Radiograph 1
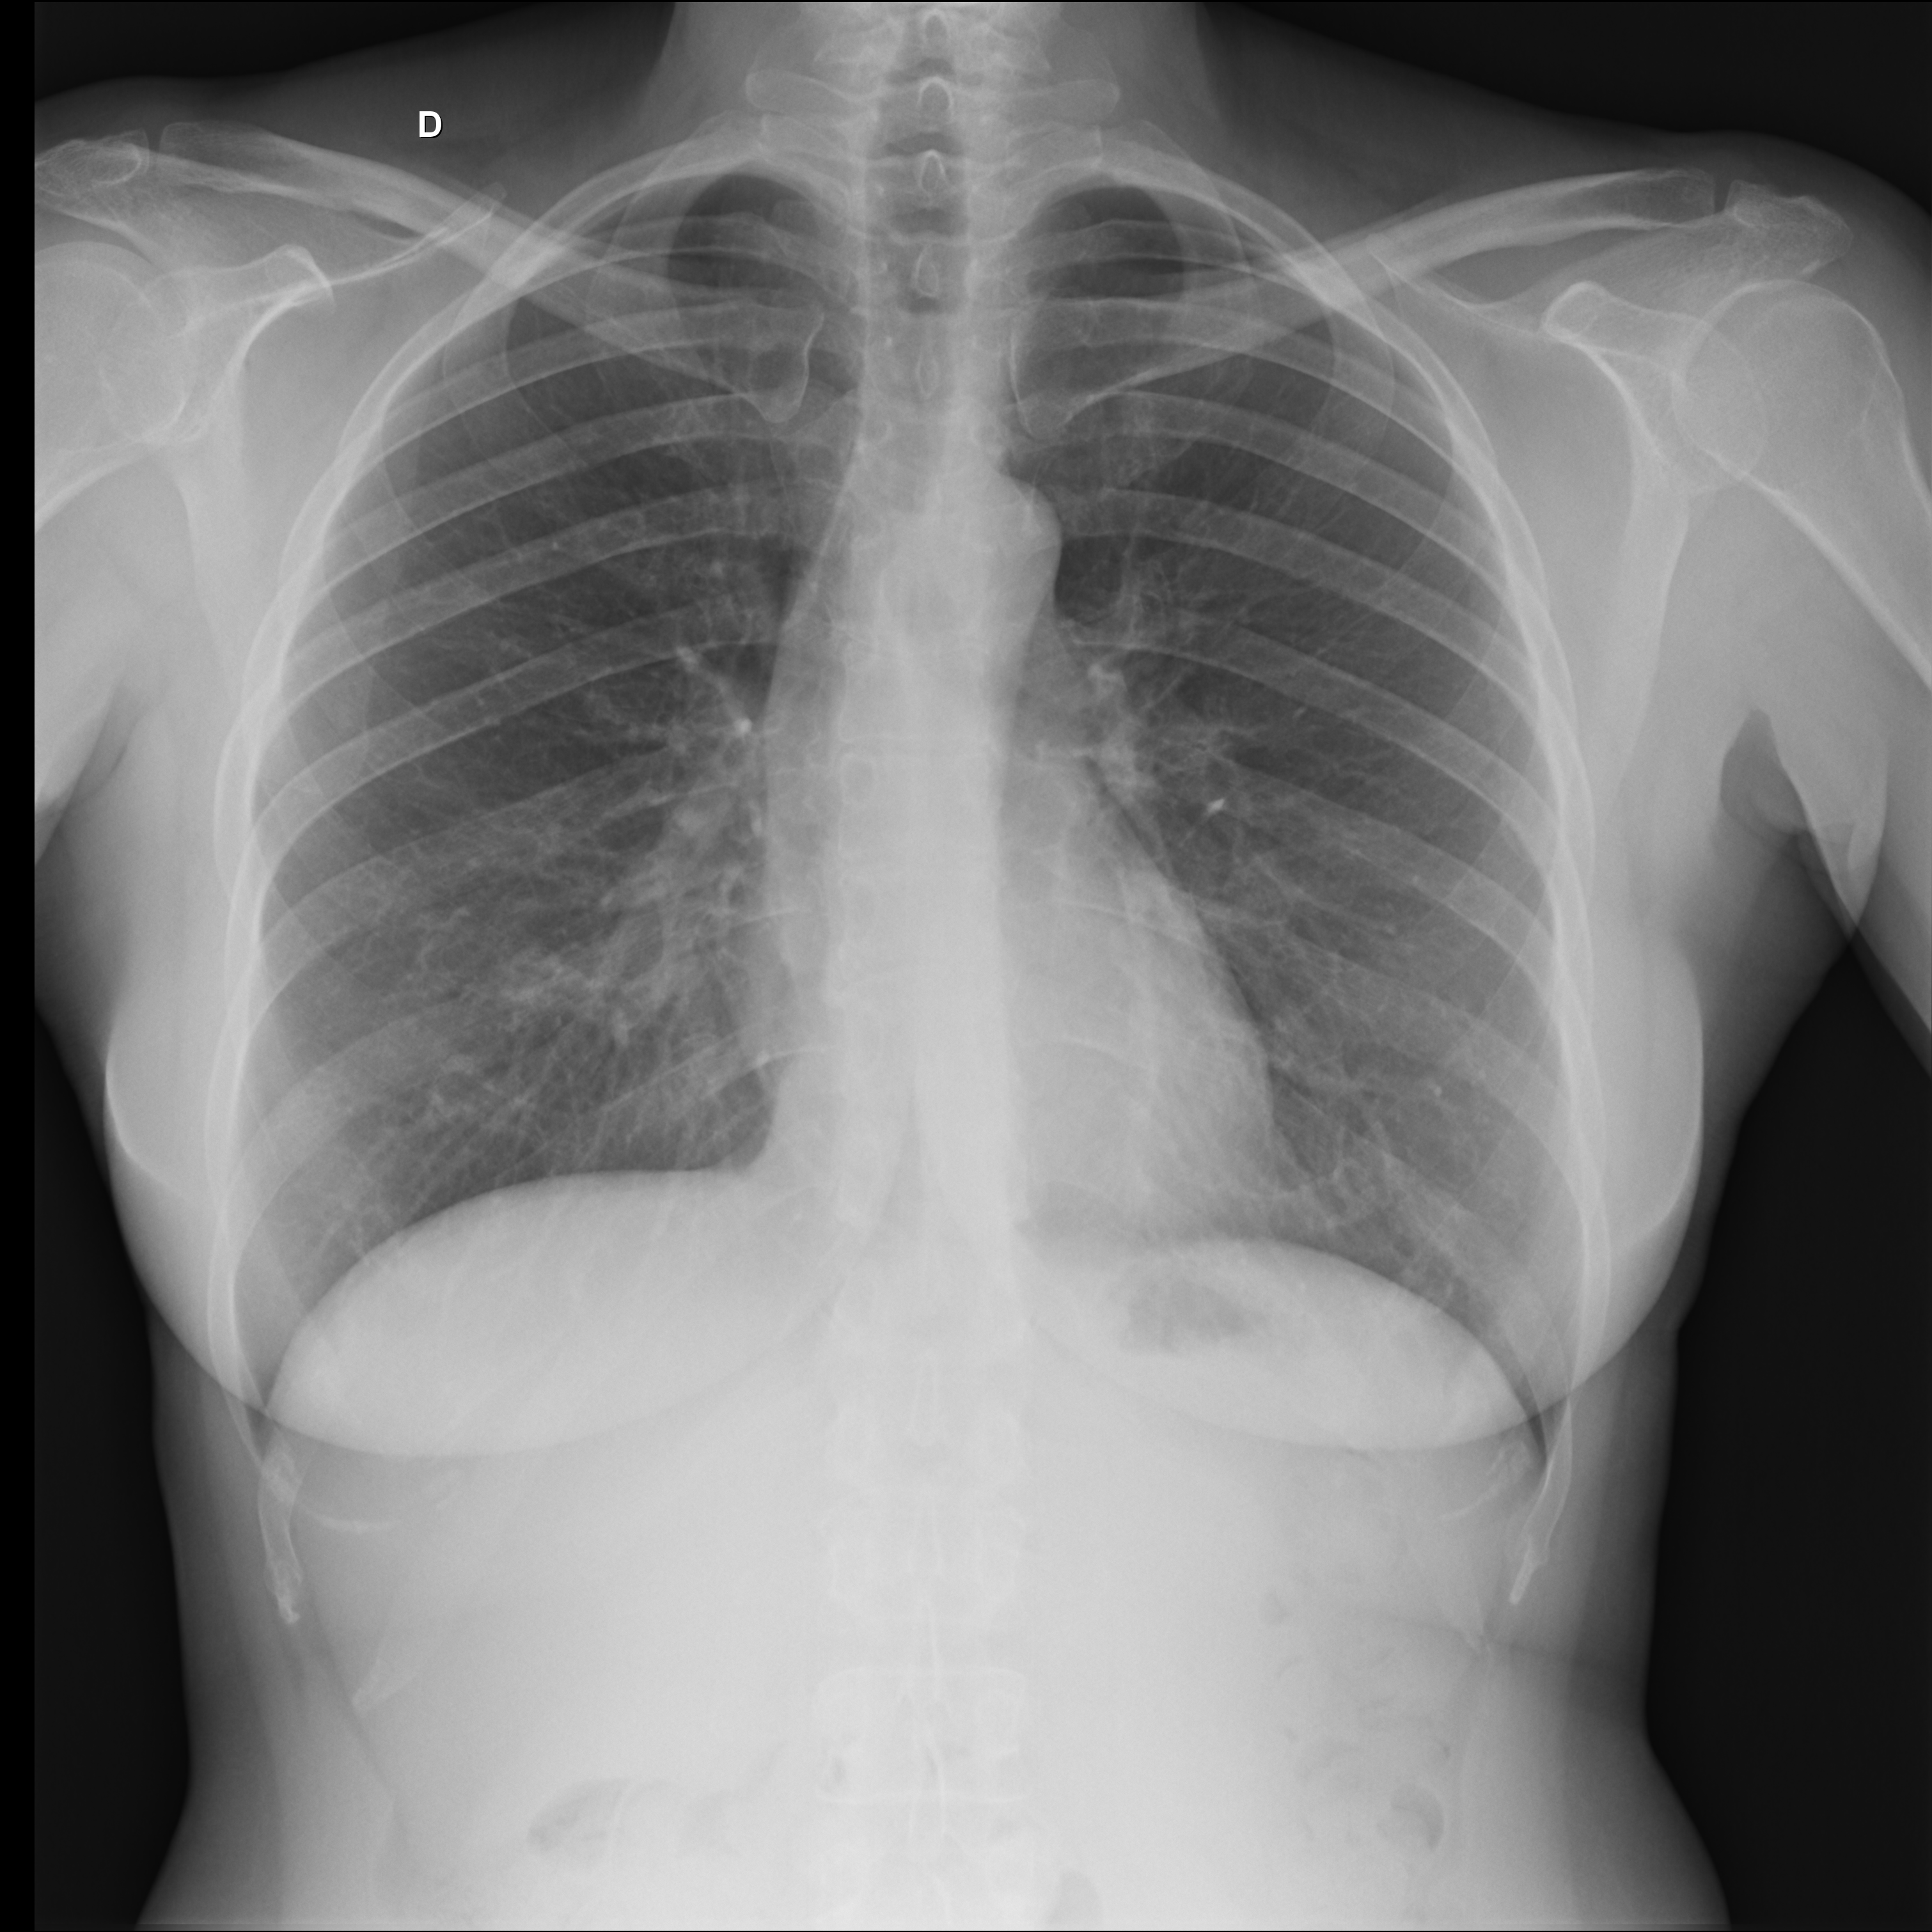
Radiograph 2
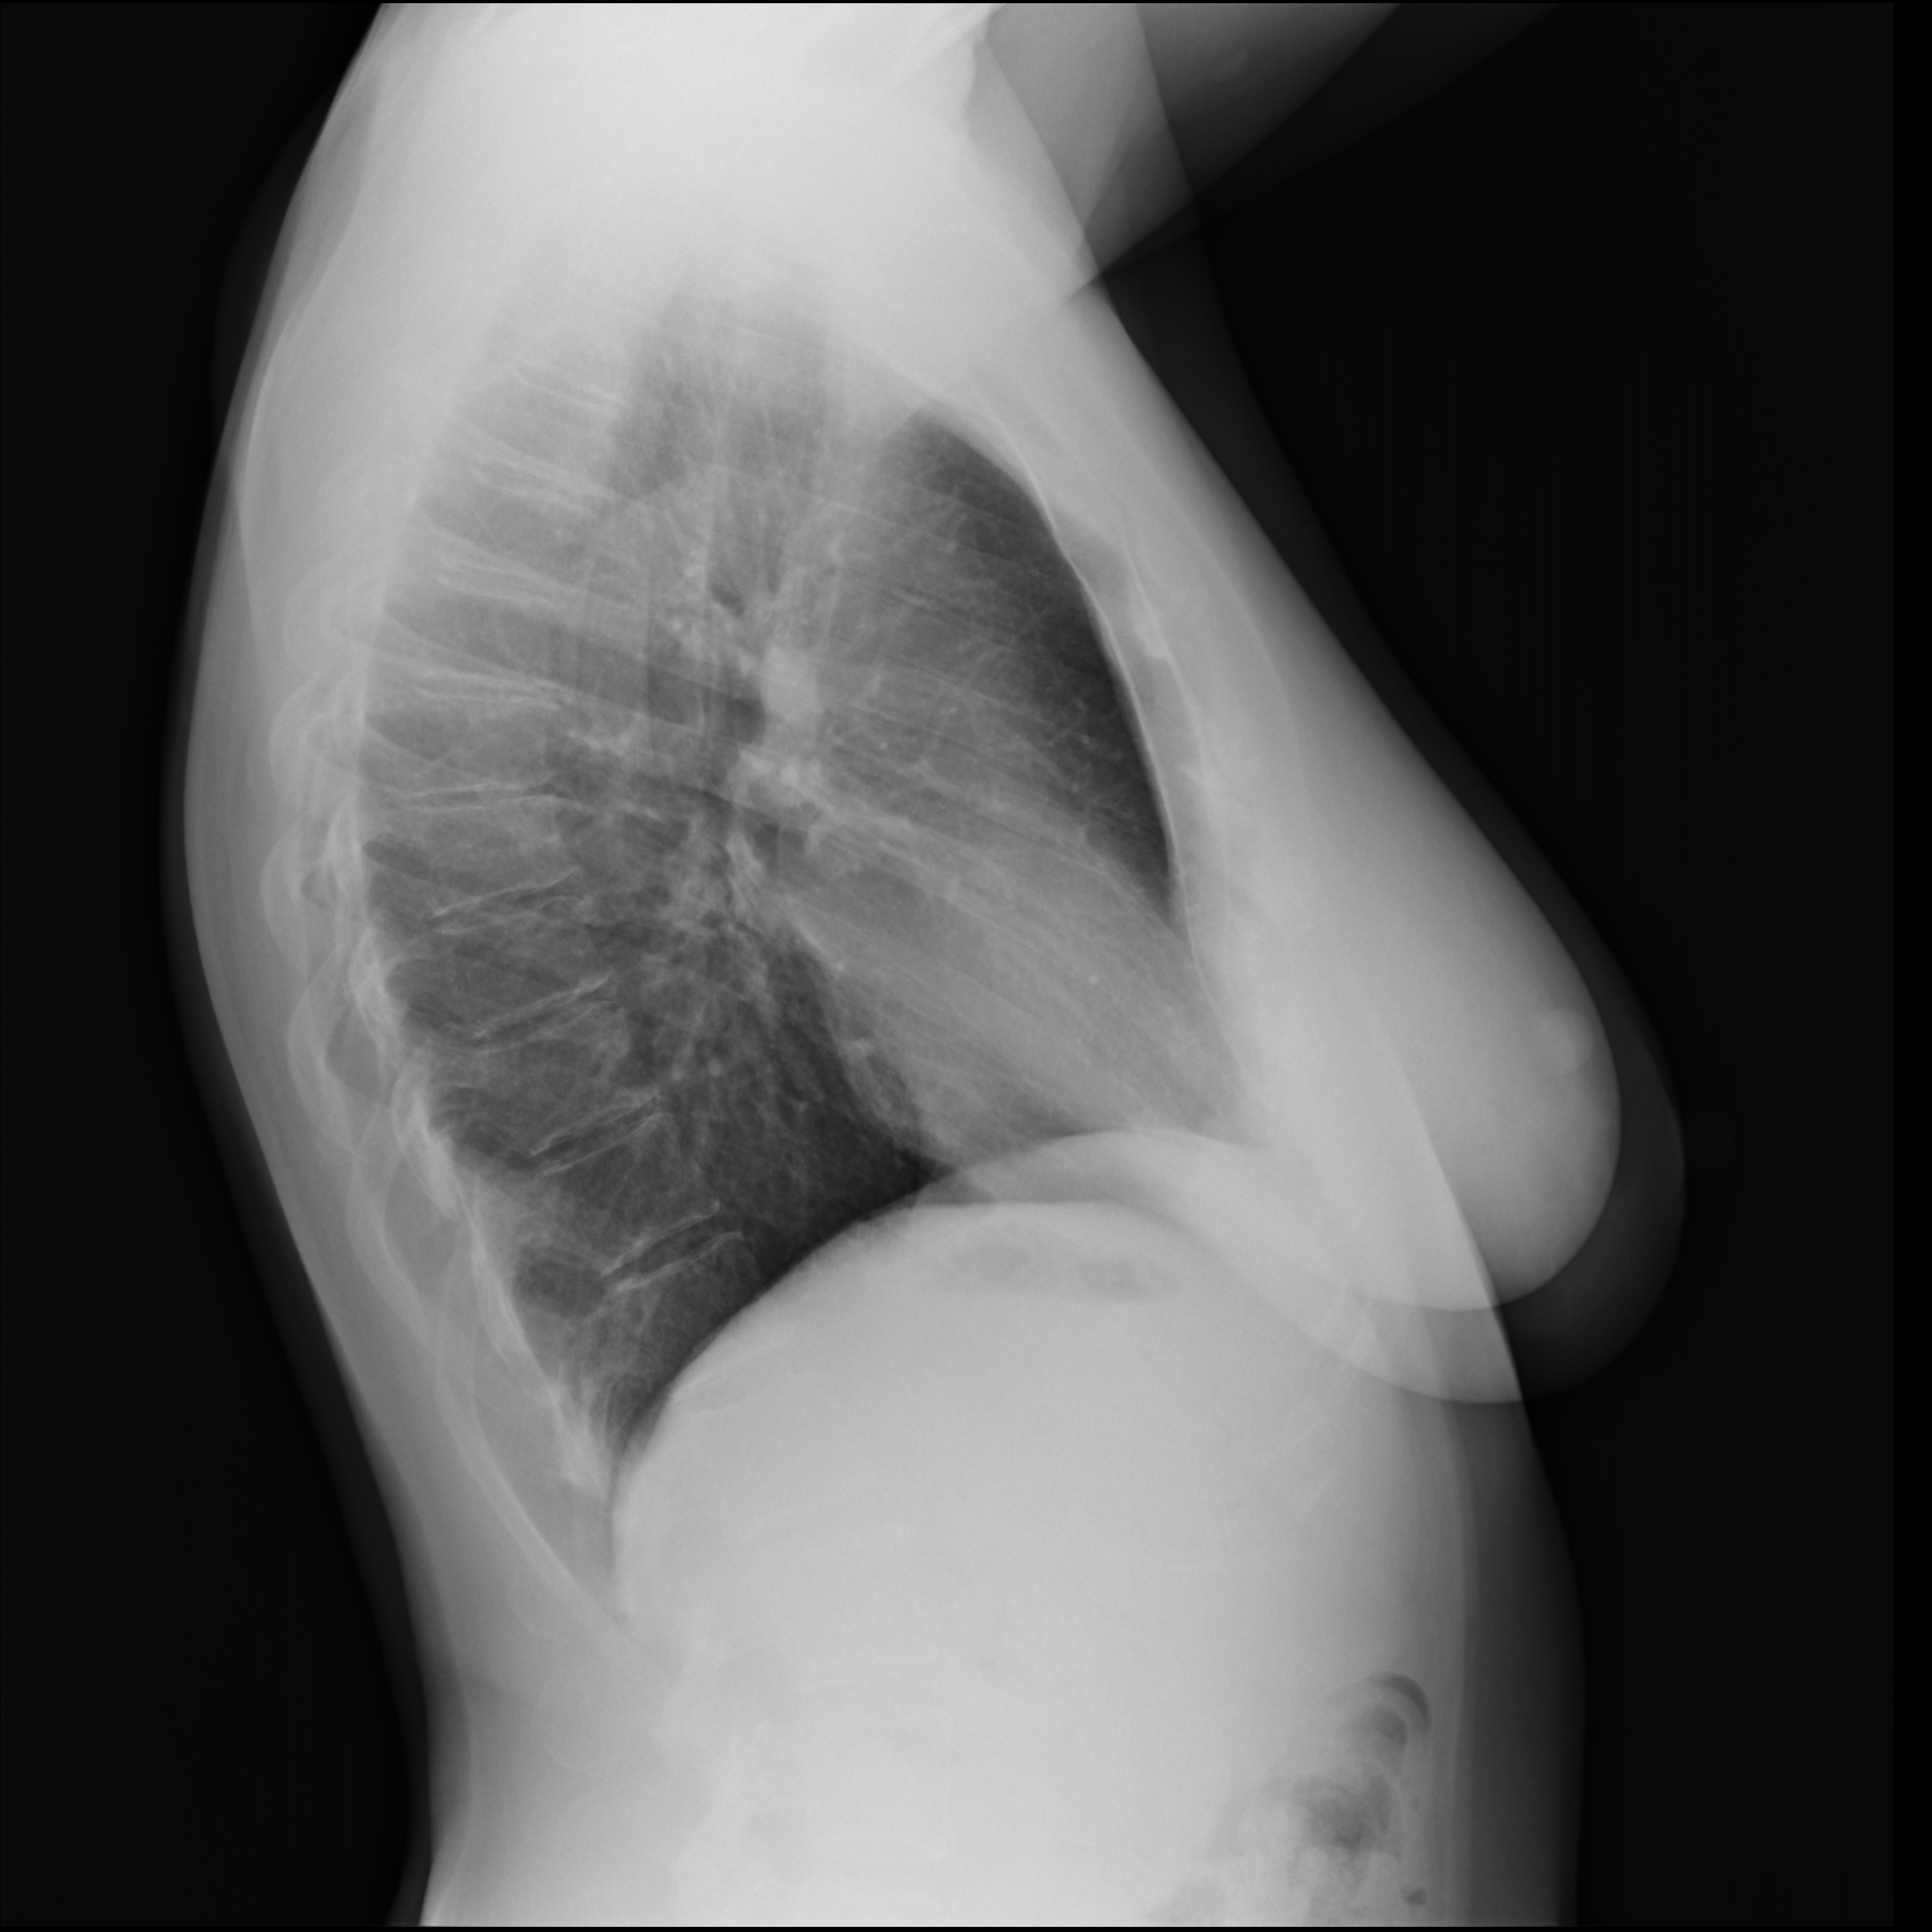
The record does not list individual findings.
Chest X-ray, two images: PA (Radiograph 1), lateral (Radiograph 2).
COVID-19 swab result:
Positive (virus detected).